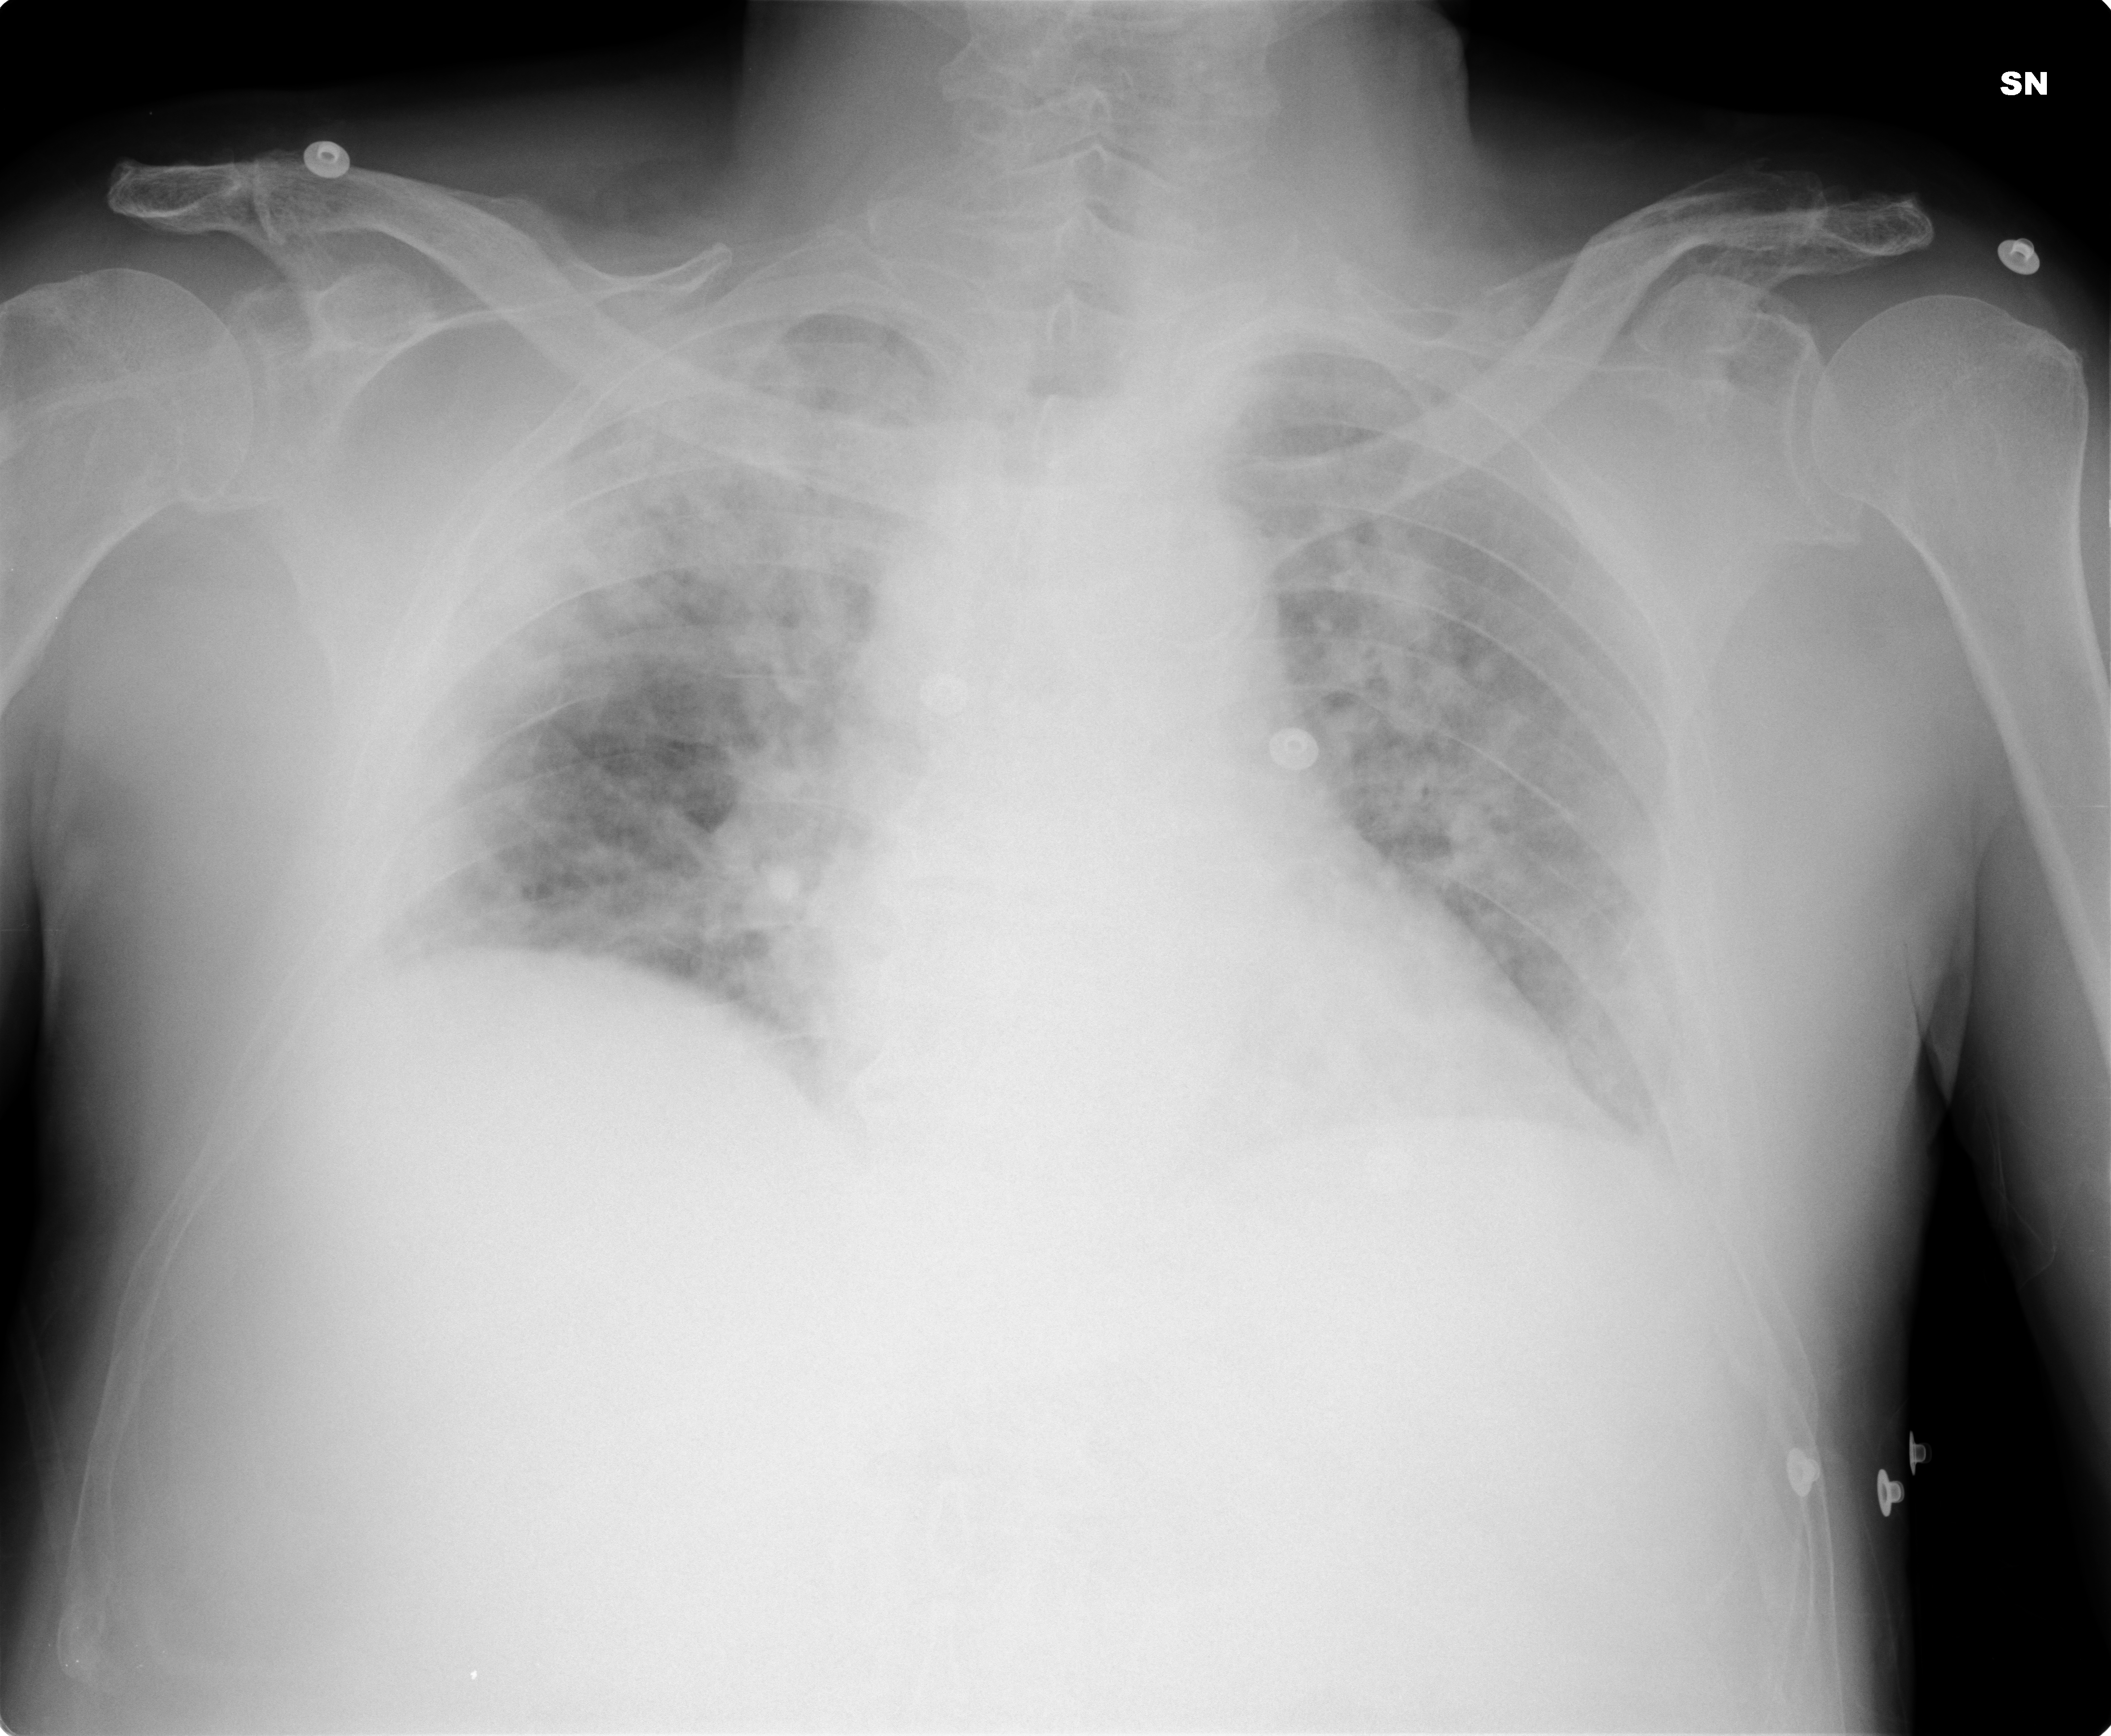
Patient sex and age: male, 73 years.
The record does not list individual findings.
Chest X-ray.
SARS-CoV-2 swab:
Positive (virus detected).
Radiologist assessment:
Abnormal (finding recorded).